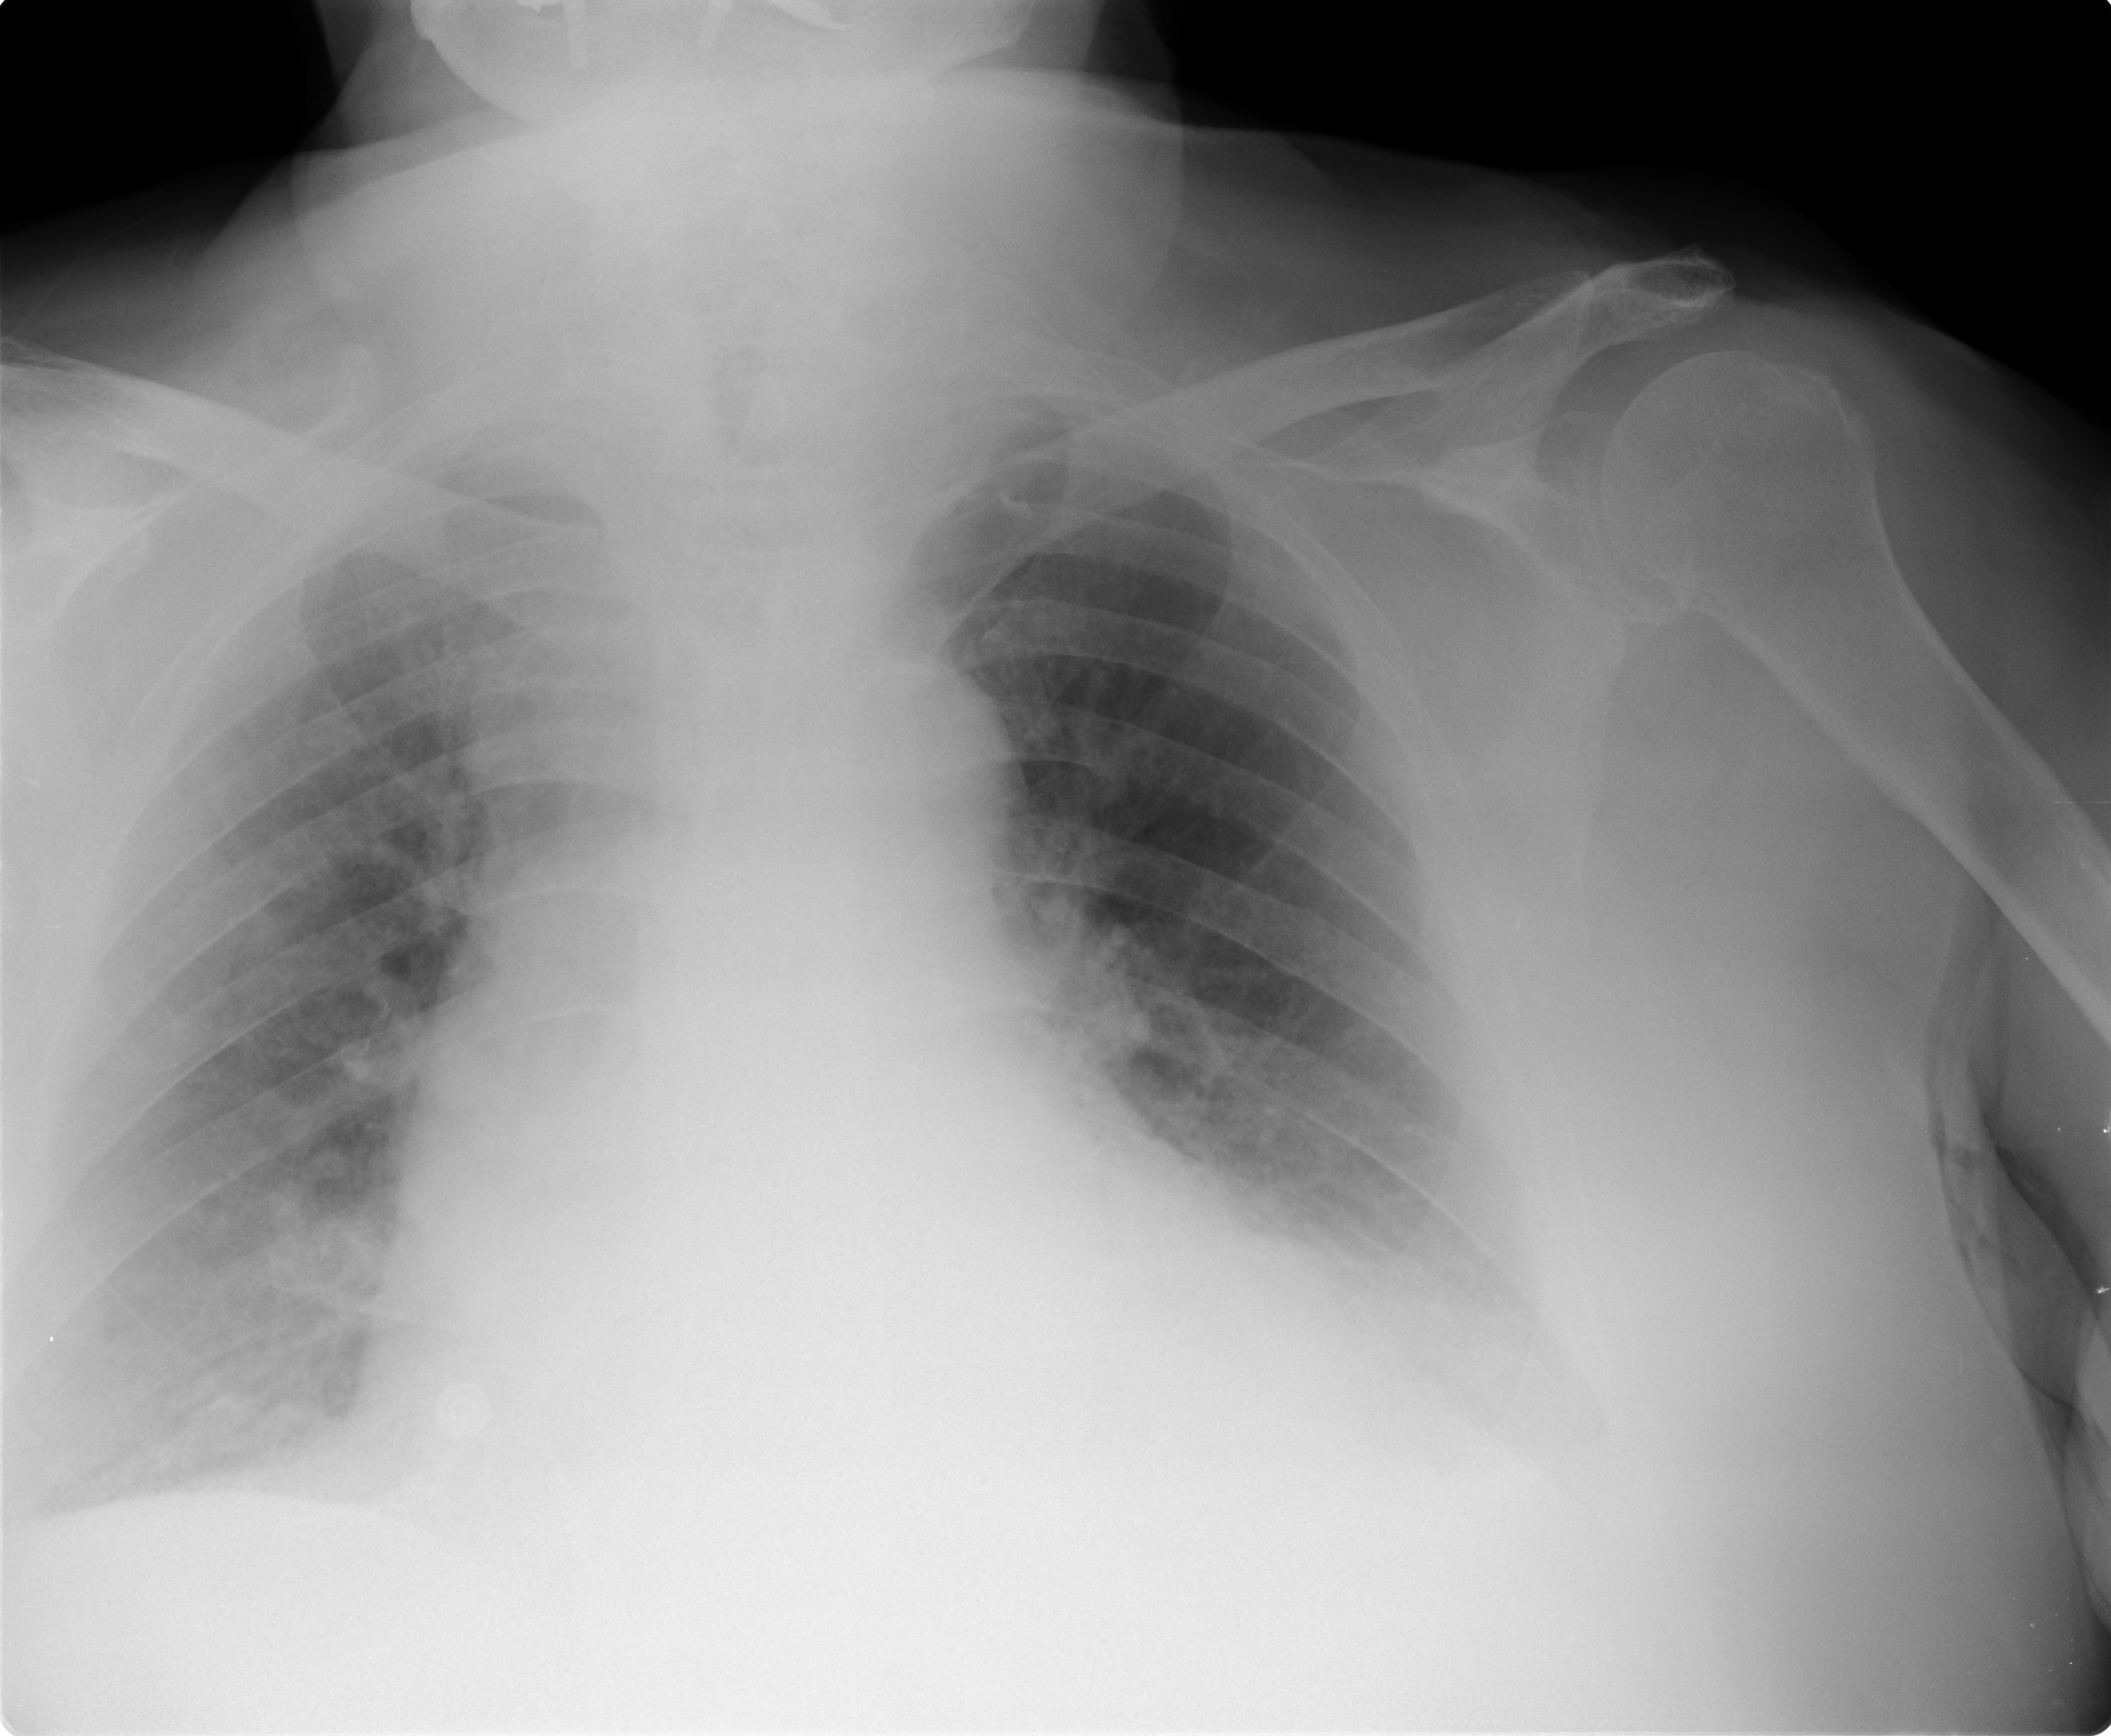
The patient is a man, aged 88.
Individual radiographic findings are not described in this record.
This is a radiograph of the chest.
The nasopharyngeal swab was negative for SARS-CoV-2.